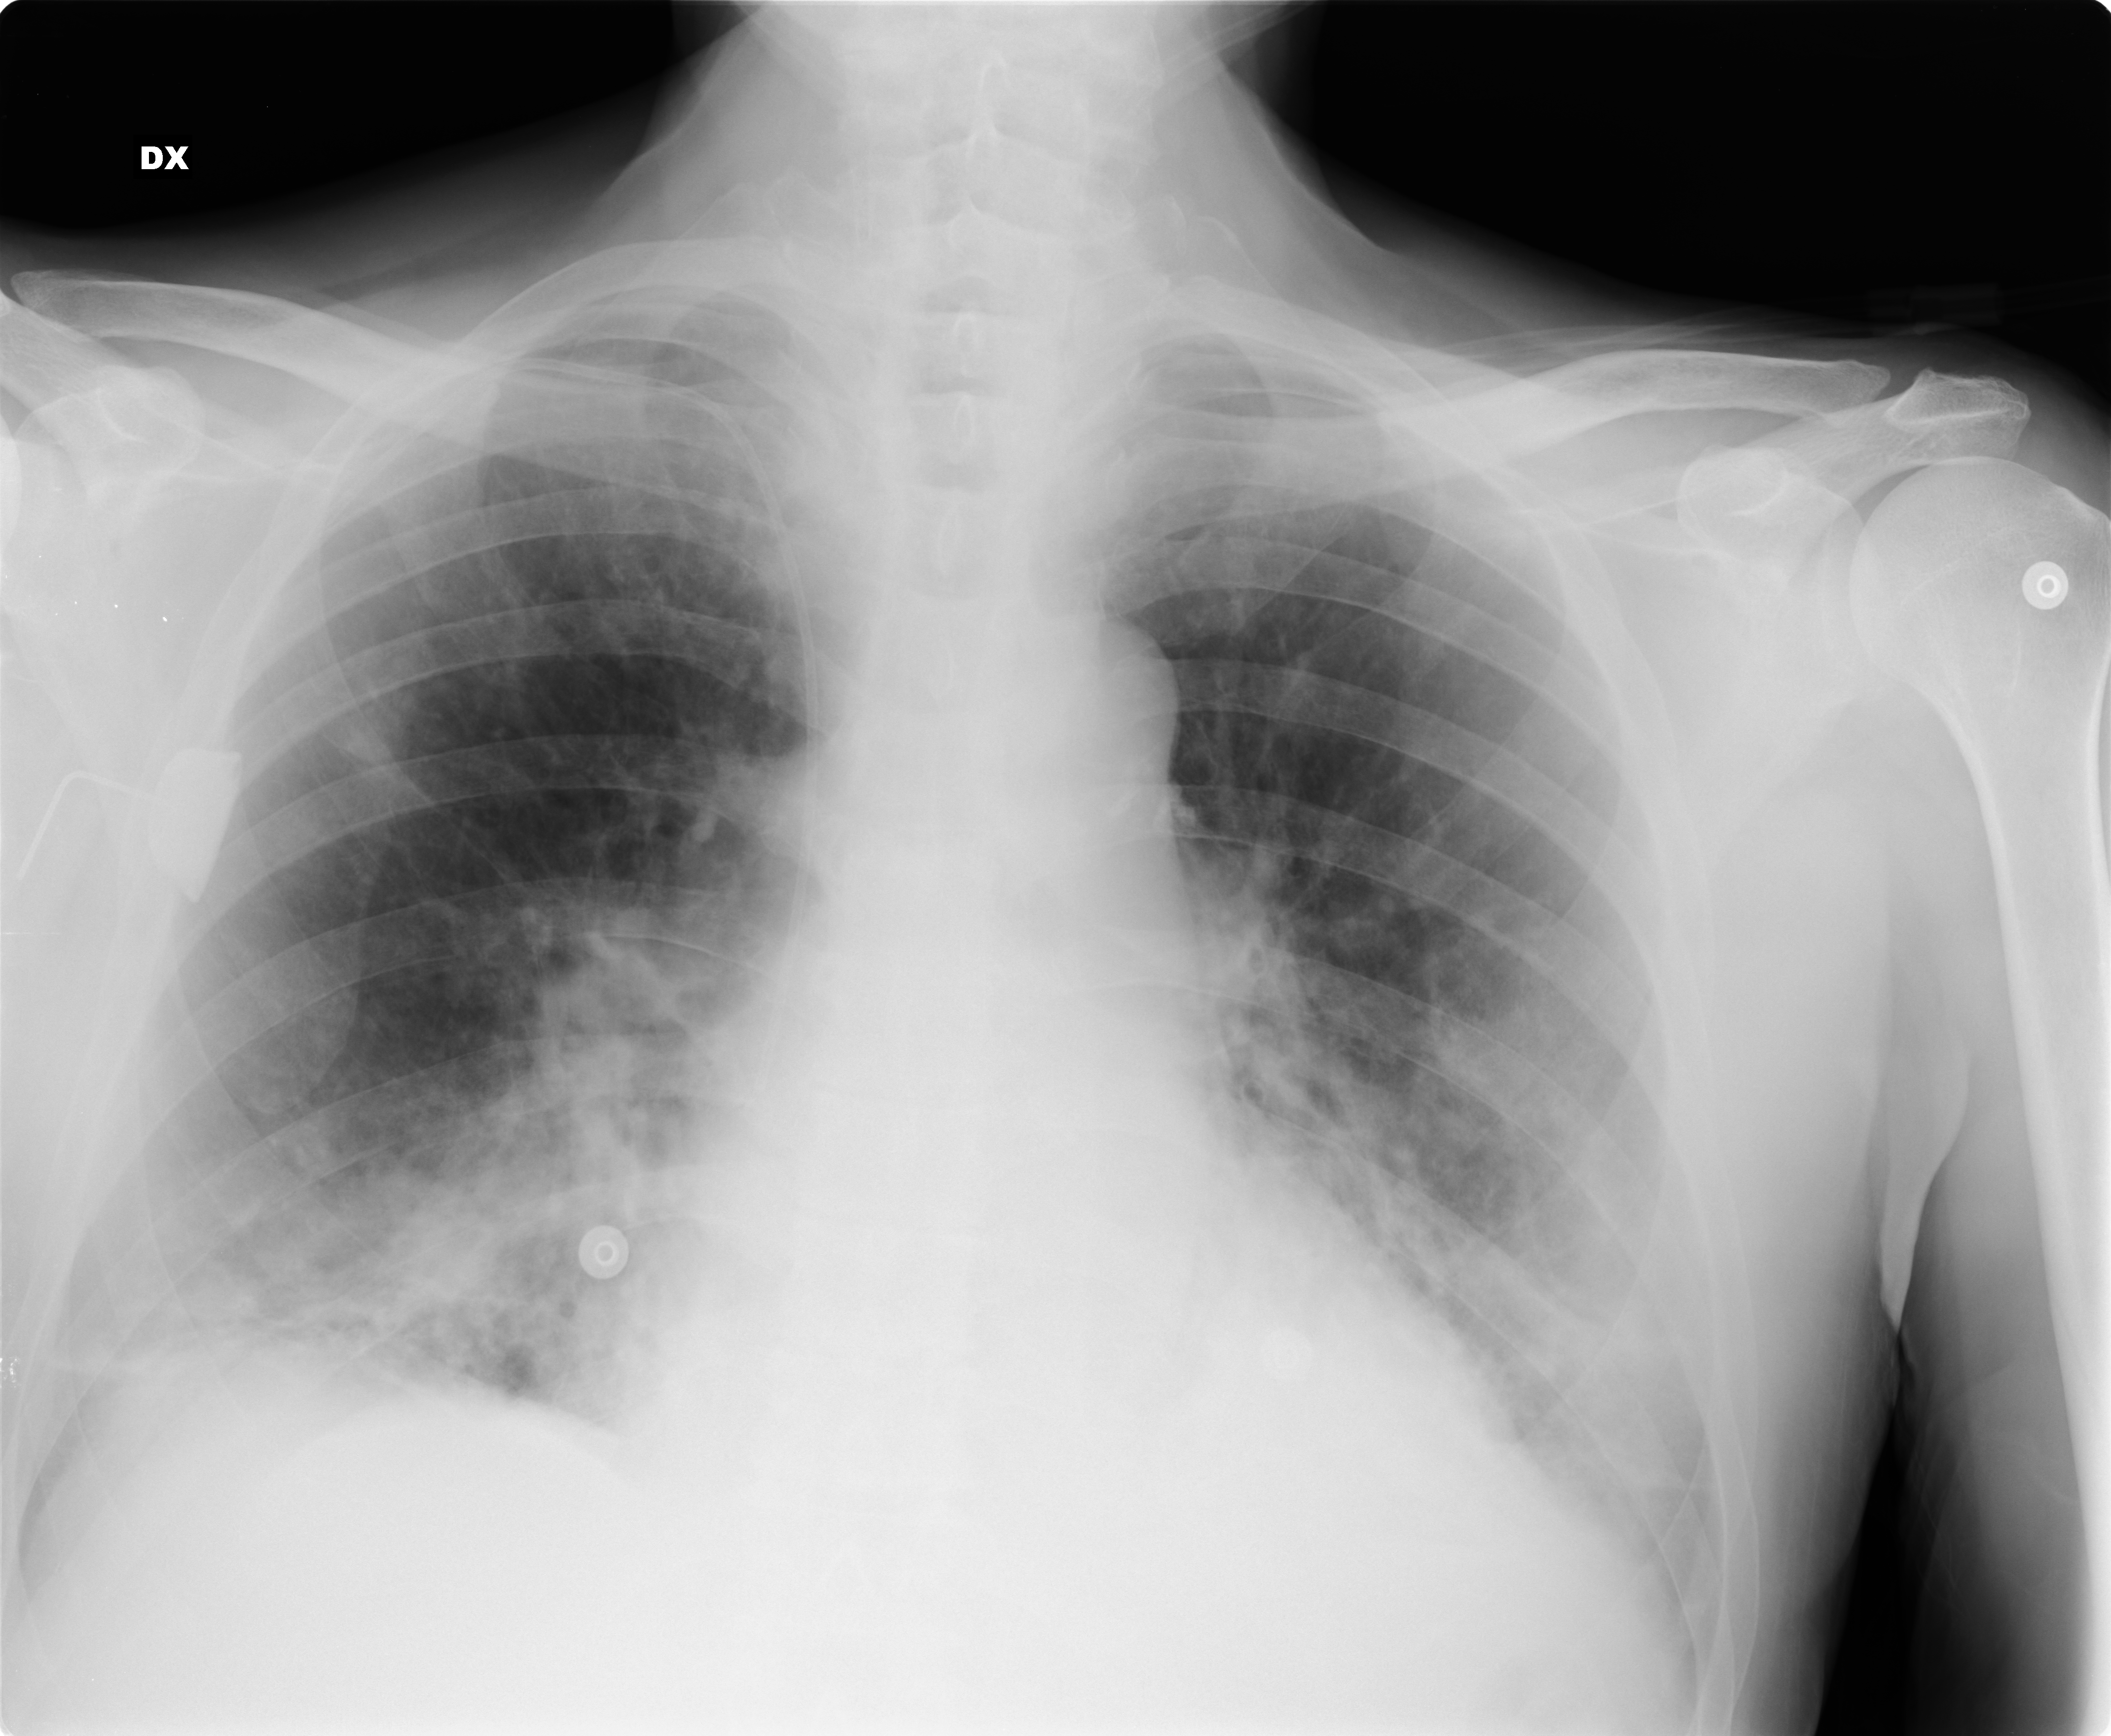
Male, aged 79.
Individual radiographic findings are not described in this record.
Chest radiograph.
On radiologist review, at least one radiological finding was present.
Laboratory testing of a nasopharyngeal swab was negative for SARS-CoV-2.